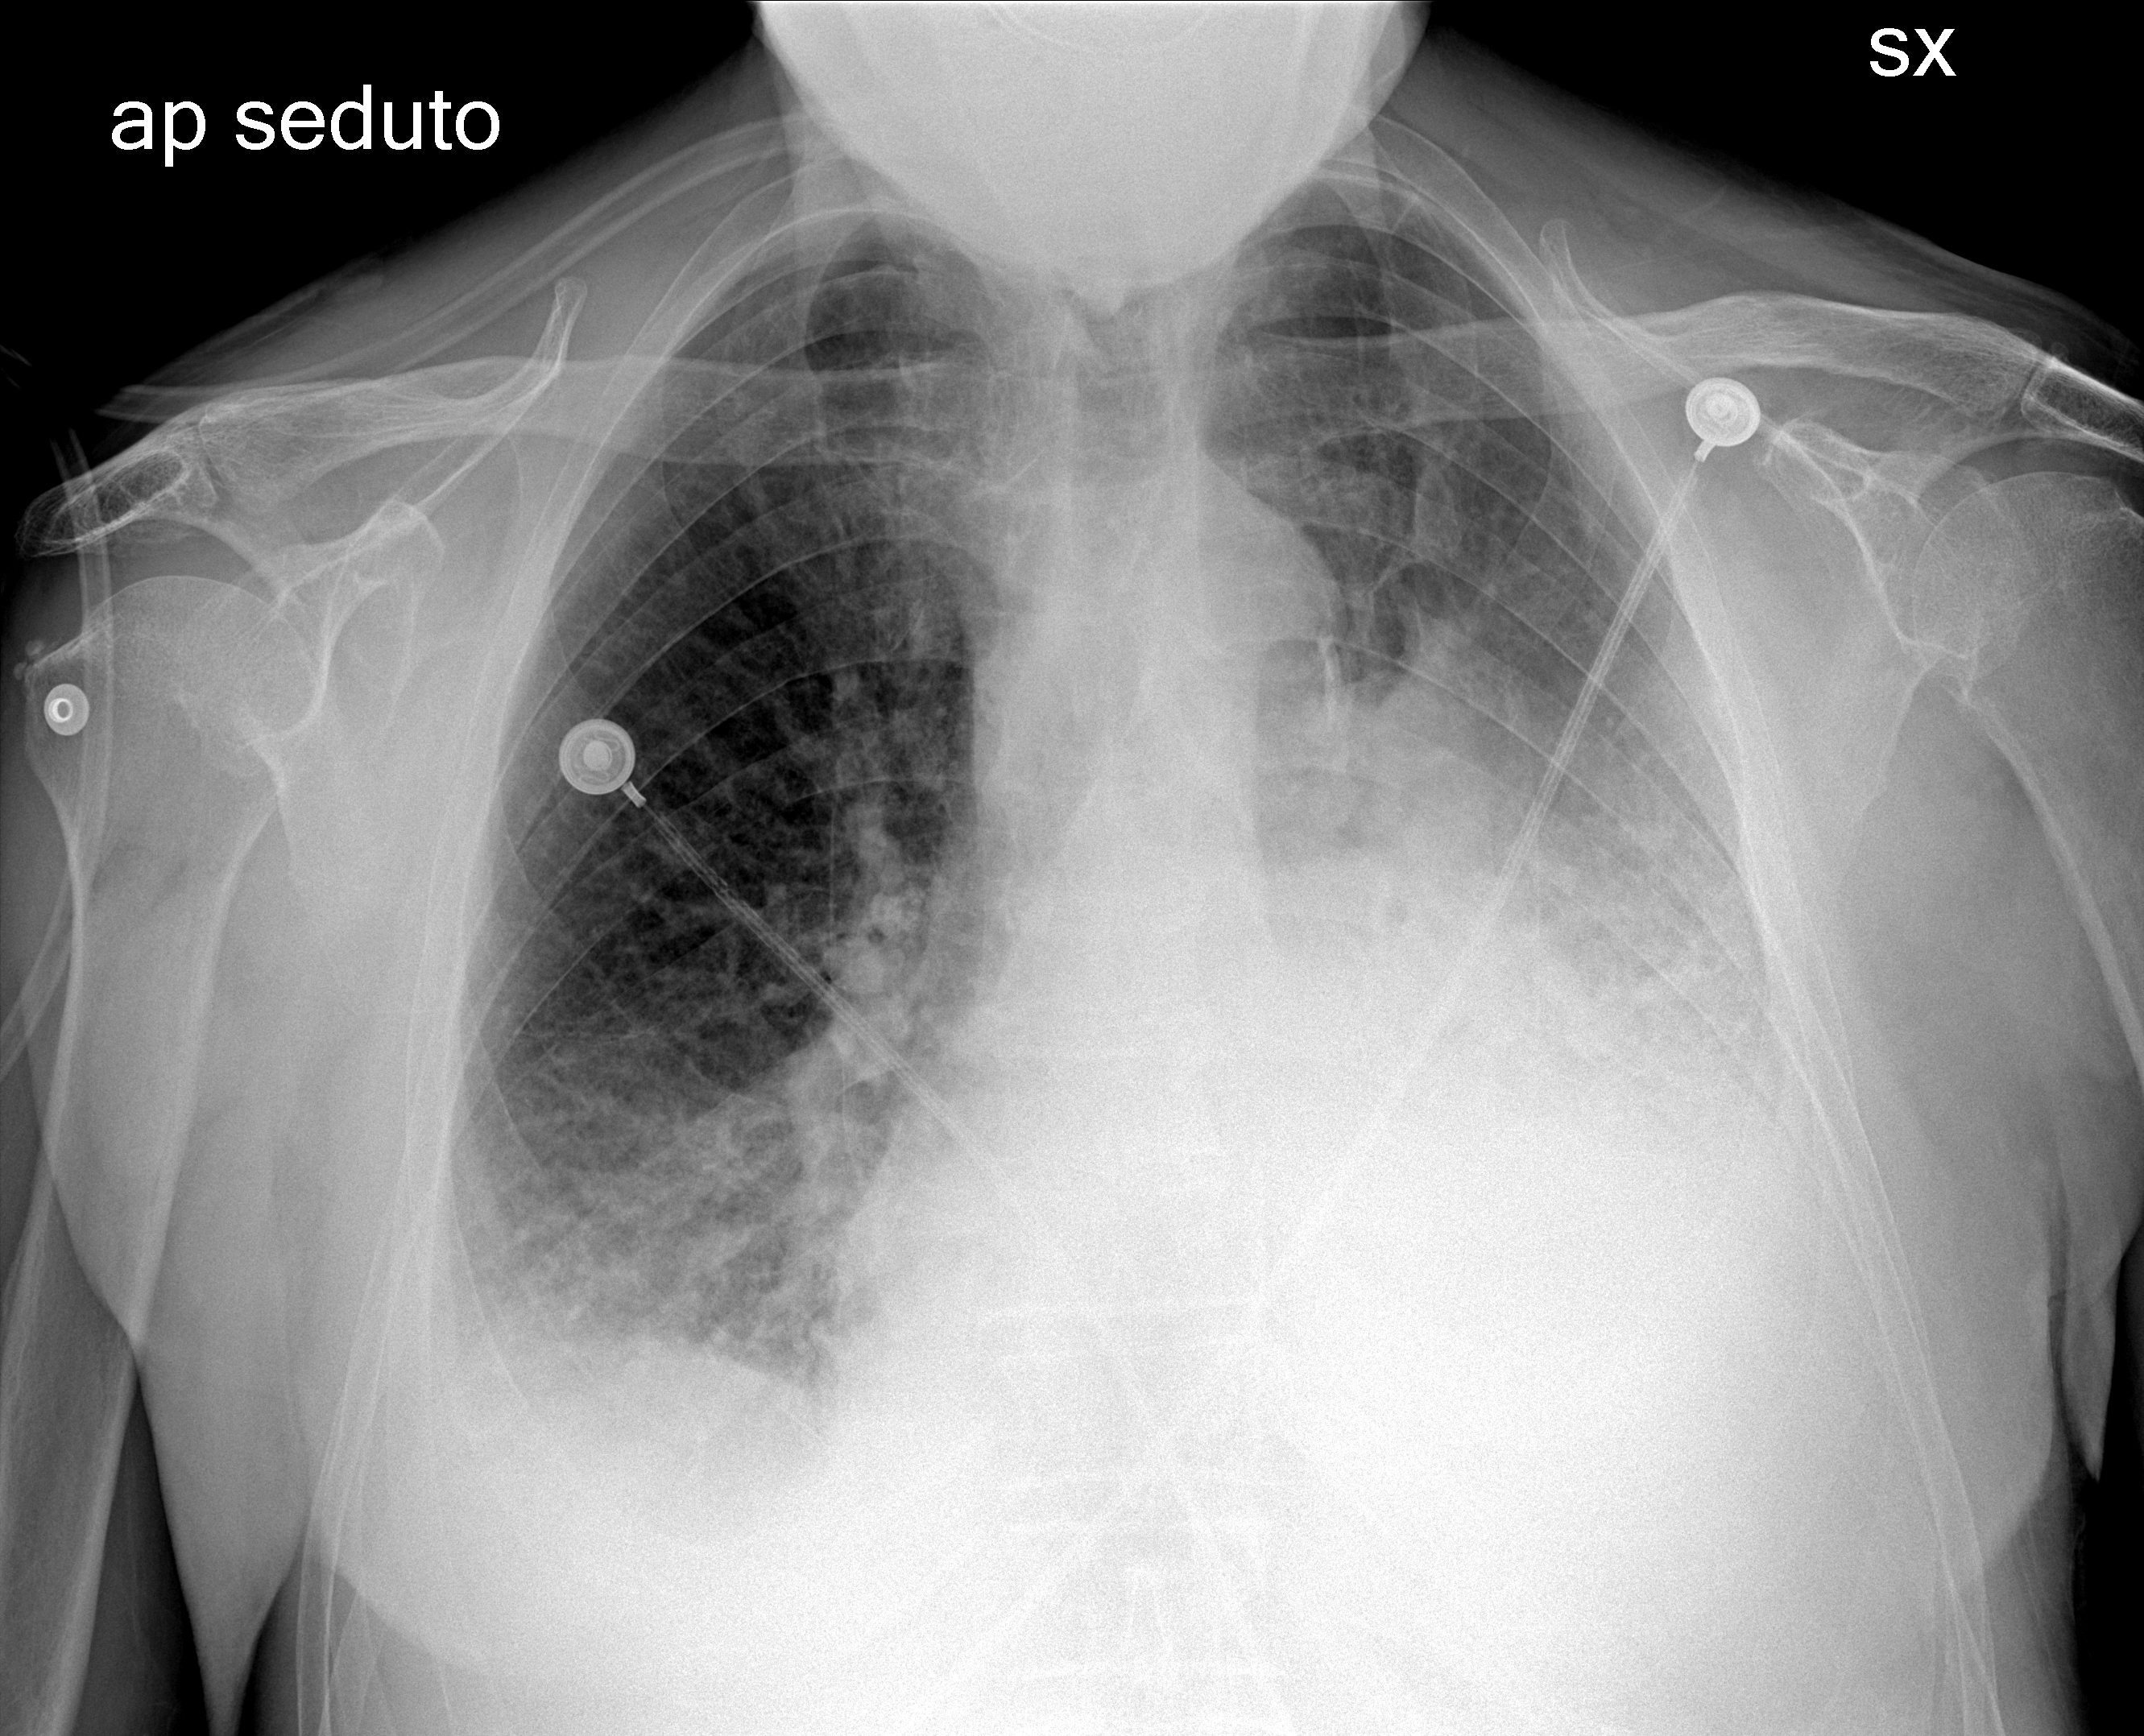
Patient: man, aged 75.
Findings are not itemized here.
Chest X-ray, AP (anteroposterior) projection.
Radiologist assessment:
Radiological finding recorded.
SARS-CoV-2 swab:
Negative (virus not detected).